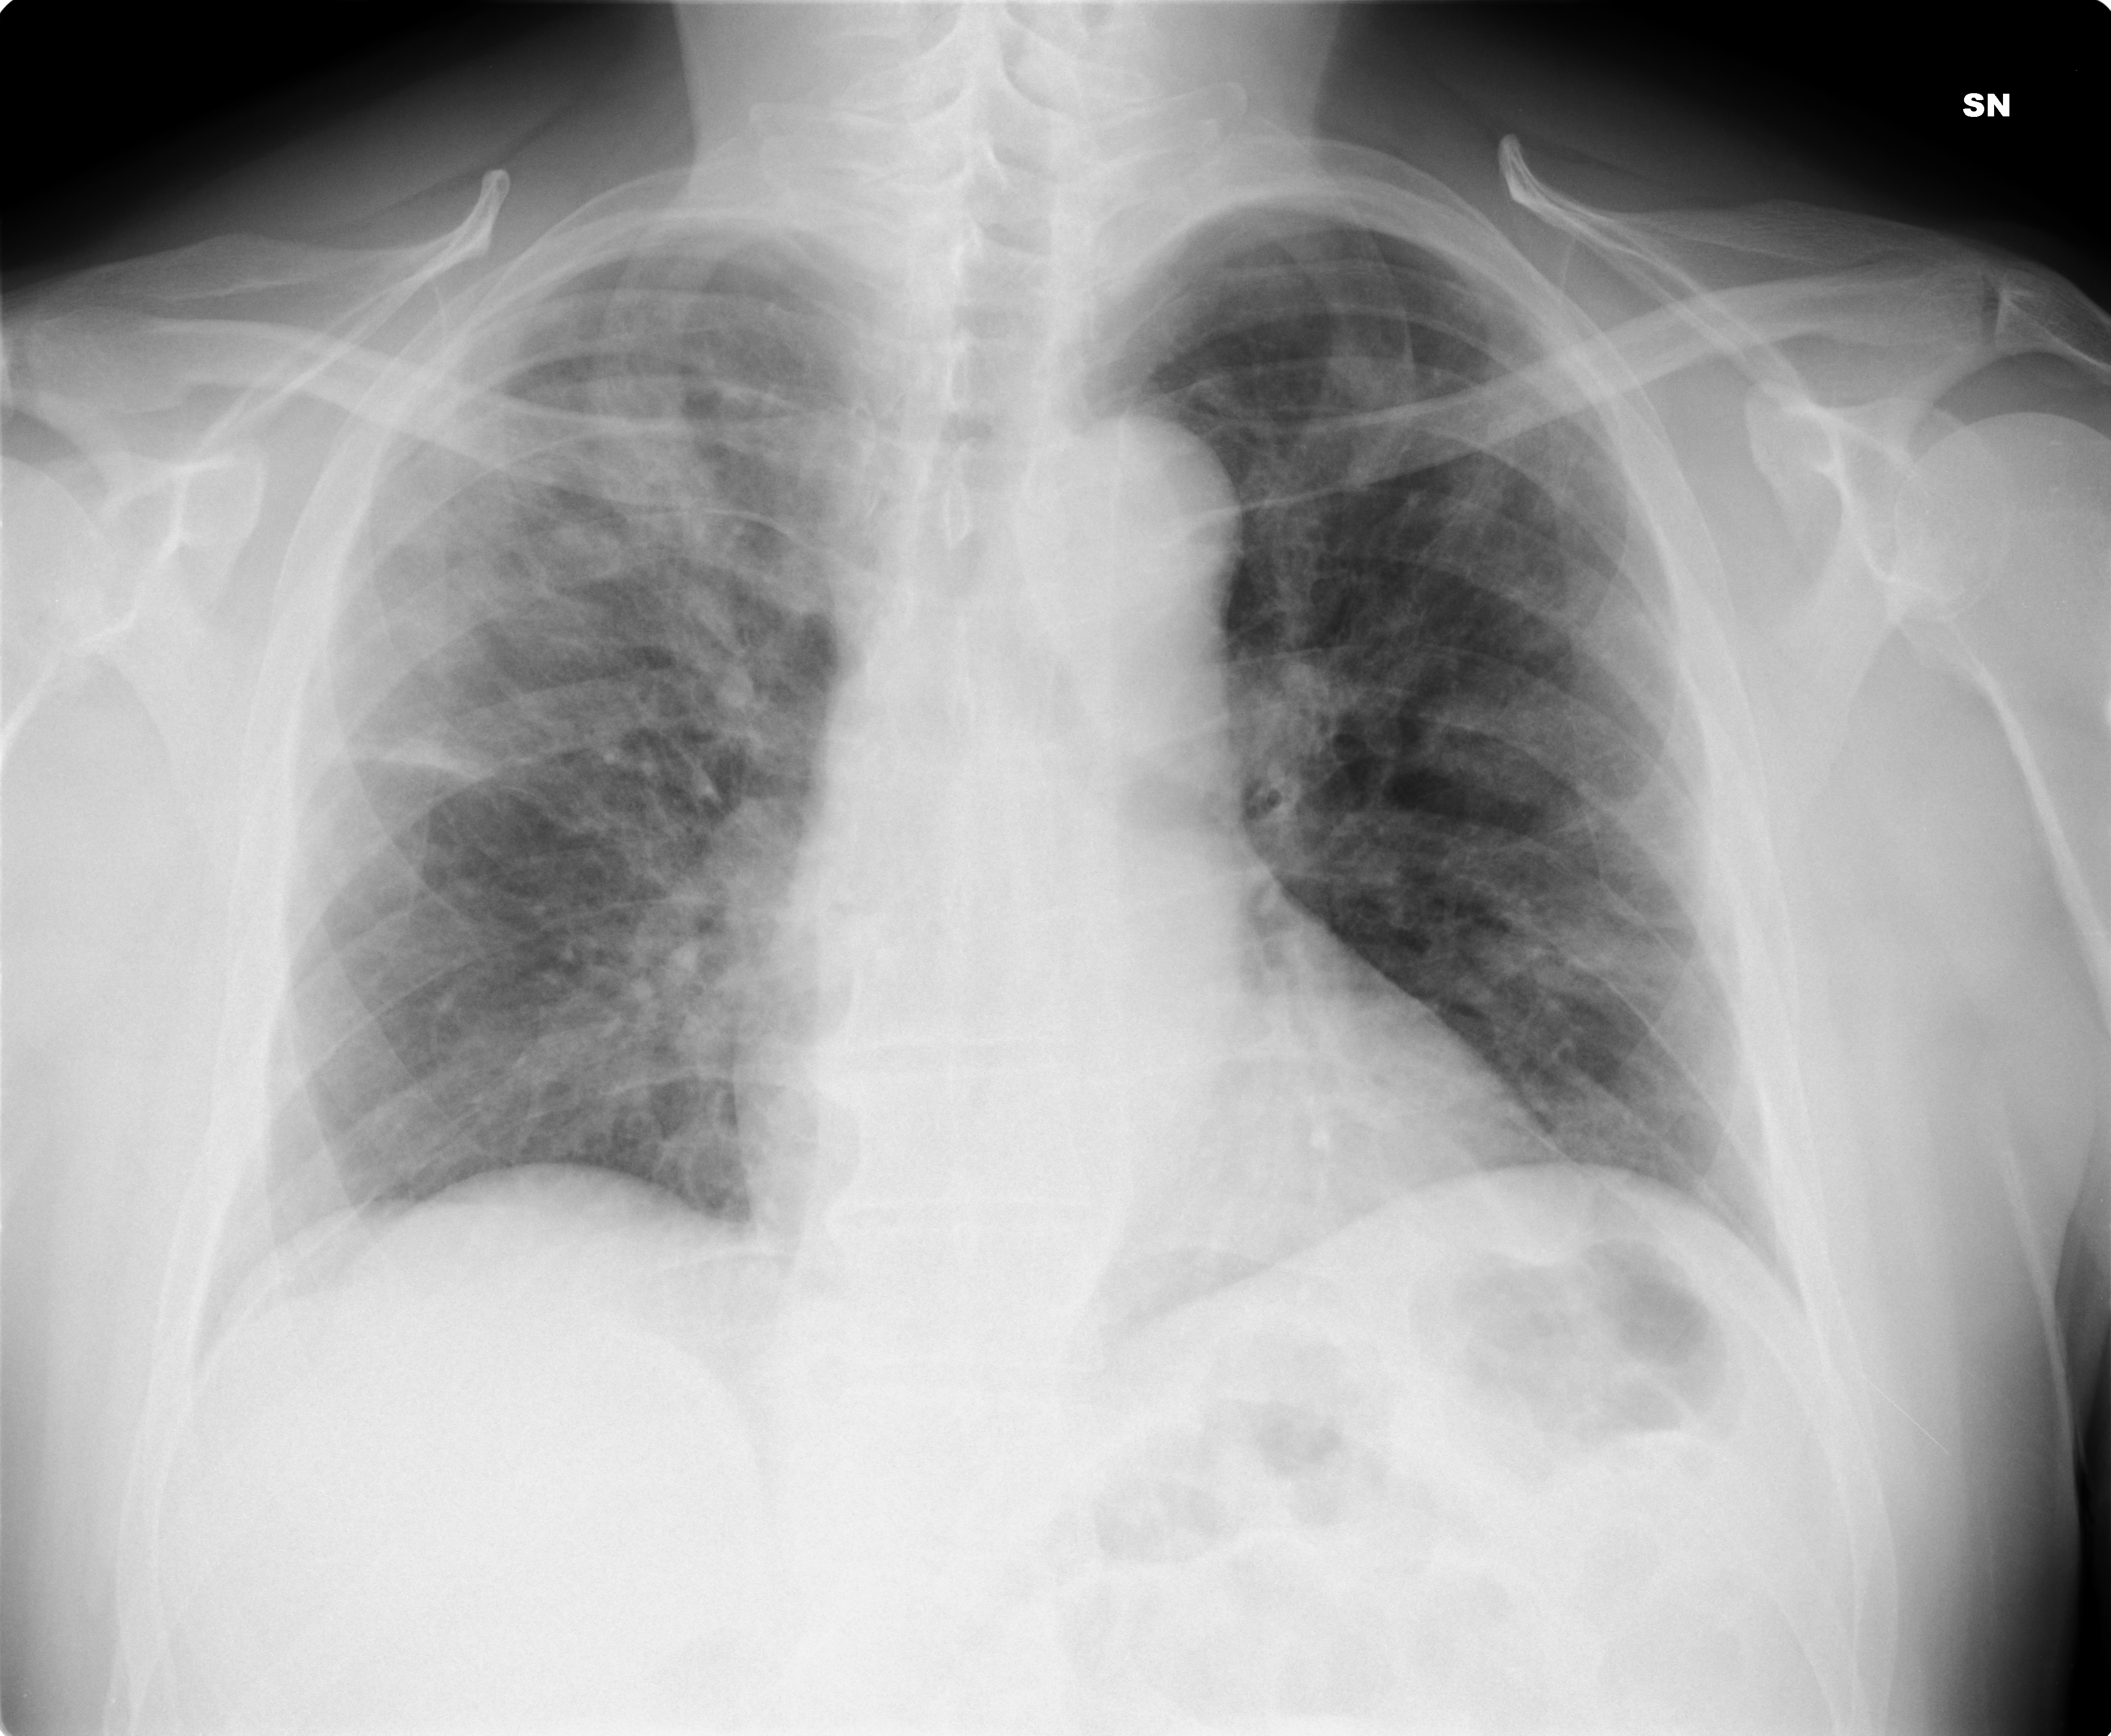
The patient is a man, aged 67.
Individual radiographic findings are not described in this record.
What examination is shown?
This is a radiograph of the chest.
Laboratory testing of a nasopharyngeal swab was positive for SARS-CoV-2.
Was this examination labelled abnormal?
Yes. Radiologists recorded an abnormal finding.